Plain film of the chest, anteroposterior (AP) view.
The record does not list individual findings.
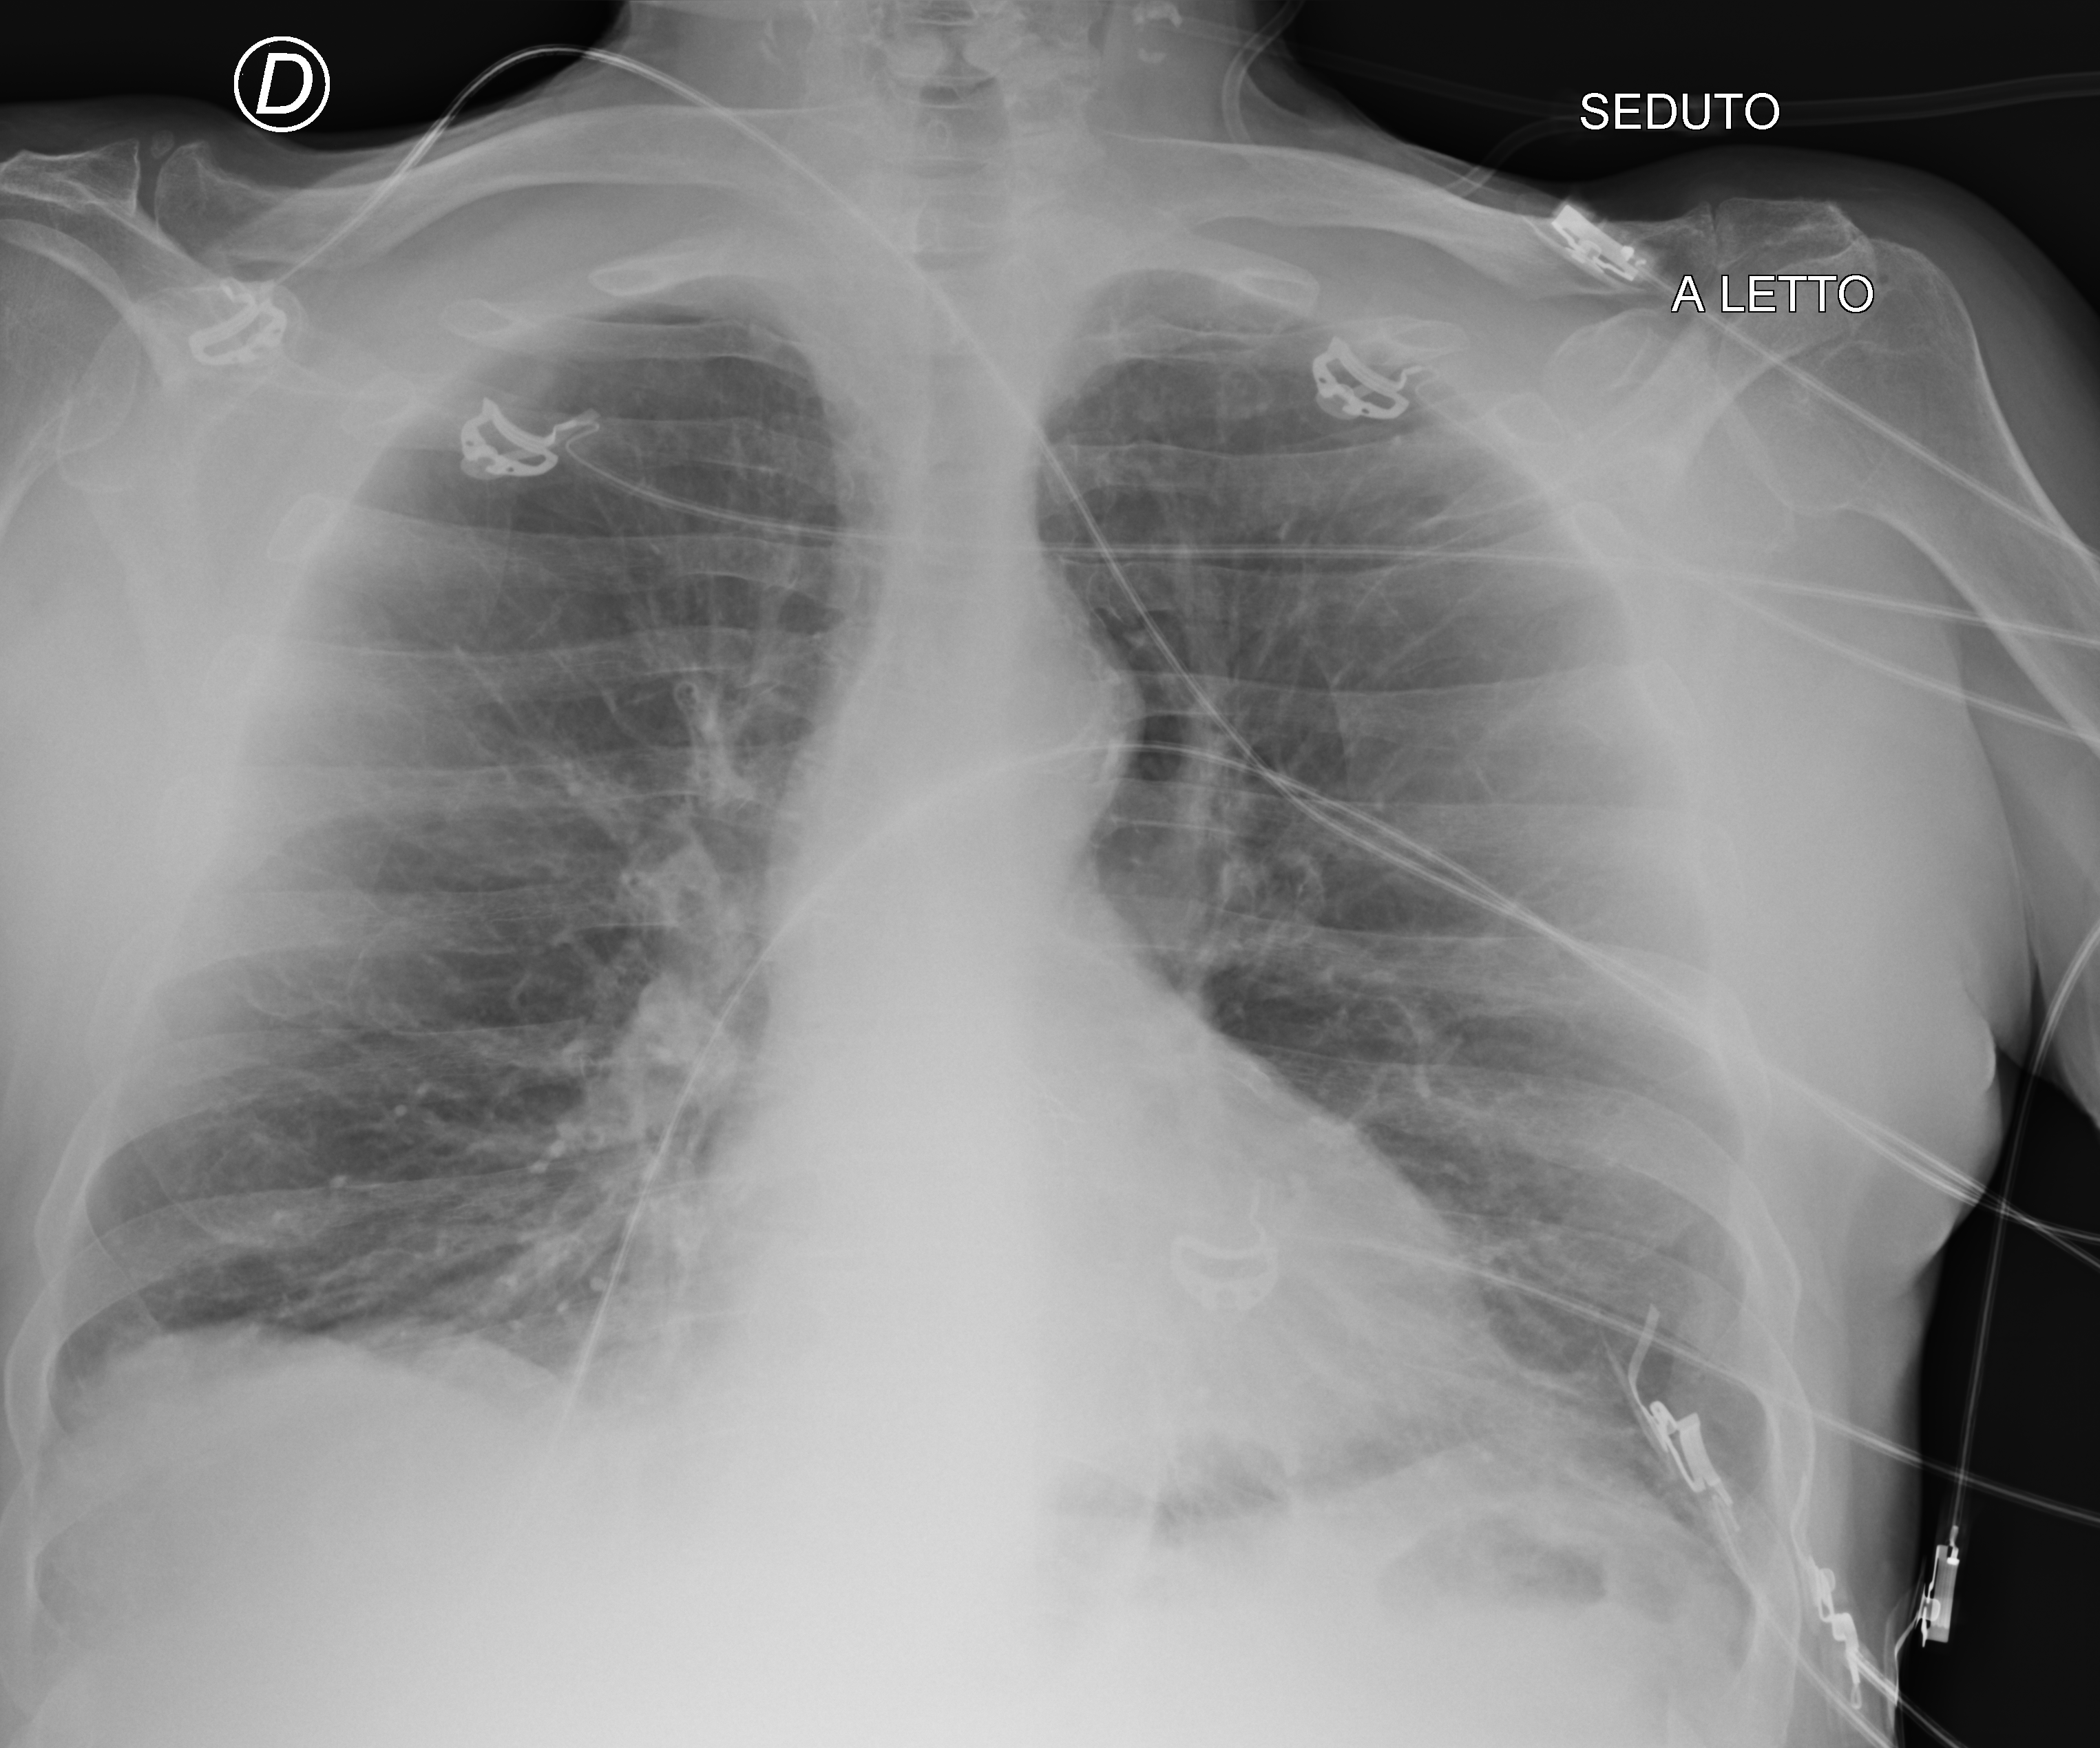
The patient tested negative for COVID-19 on a nasopharyngeal swab.
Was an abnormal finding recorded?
Yes. At least one radiological finding was recorded.